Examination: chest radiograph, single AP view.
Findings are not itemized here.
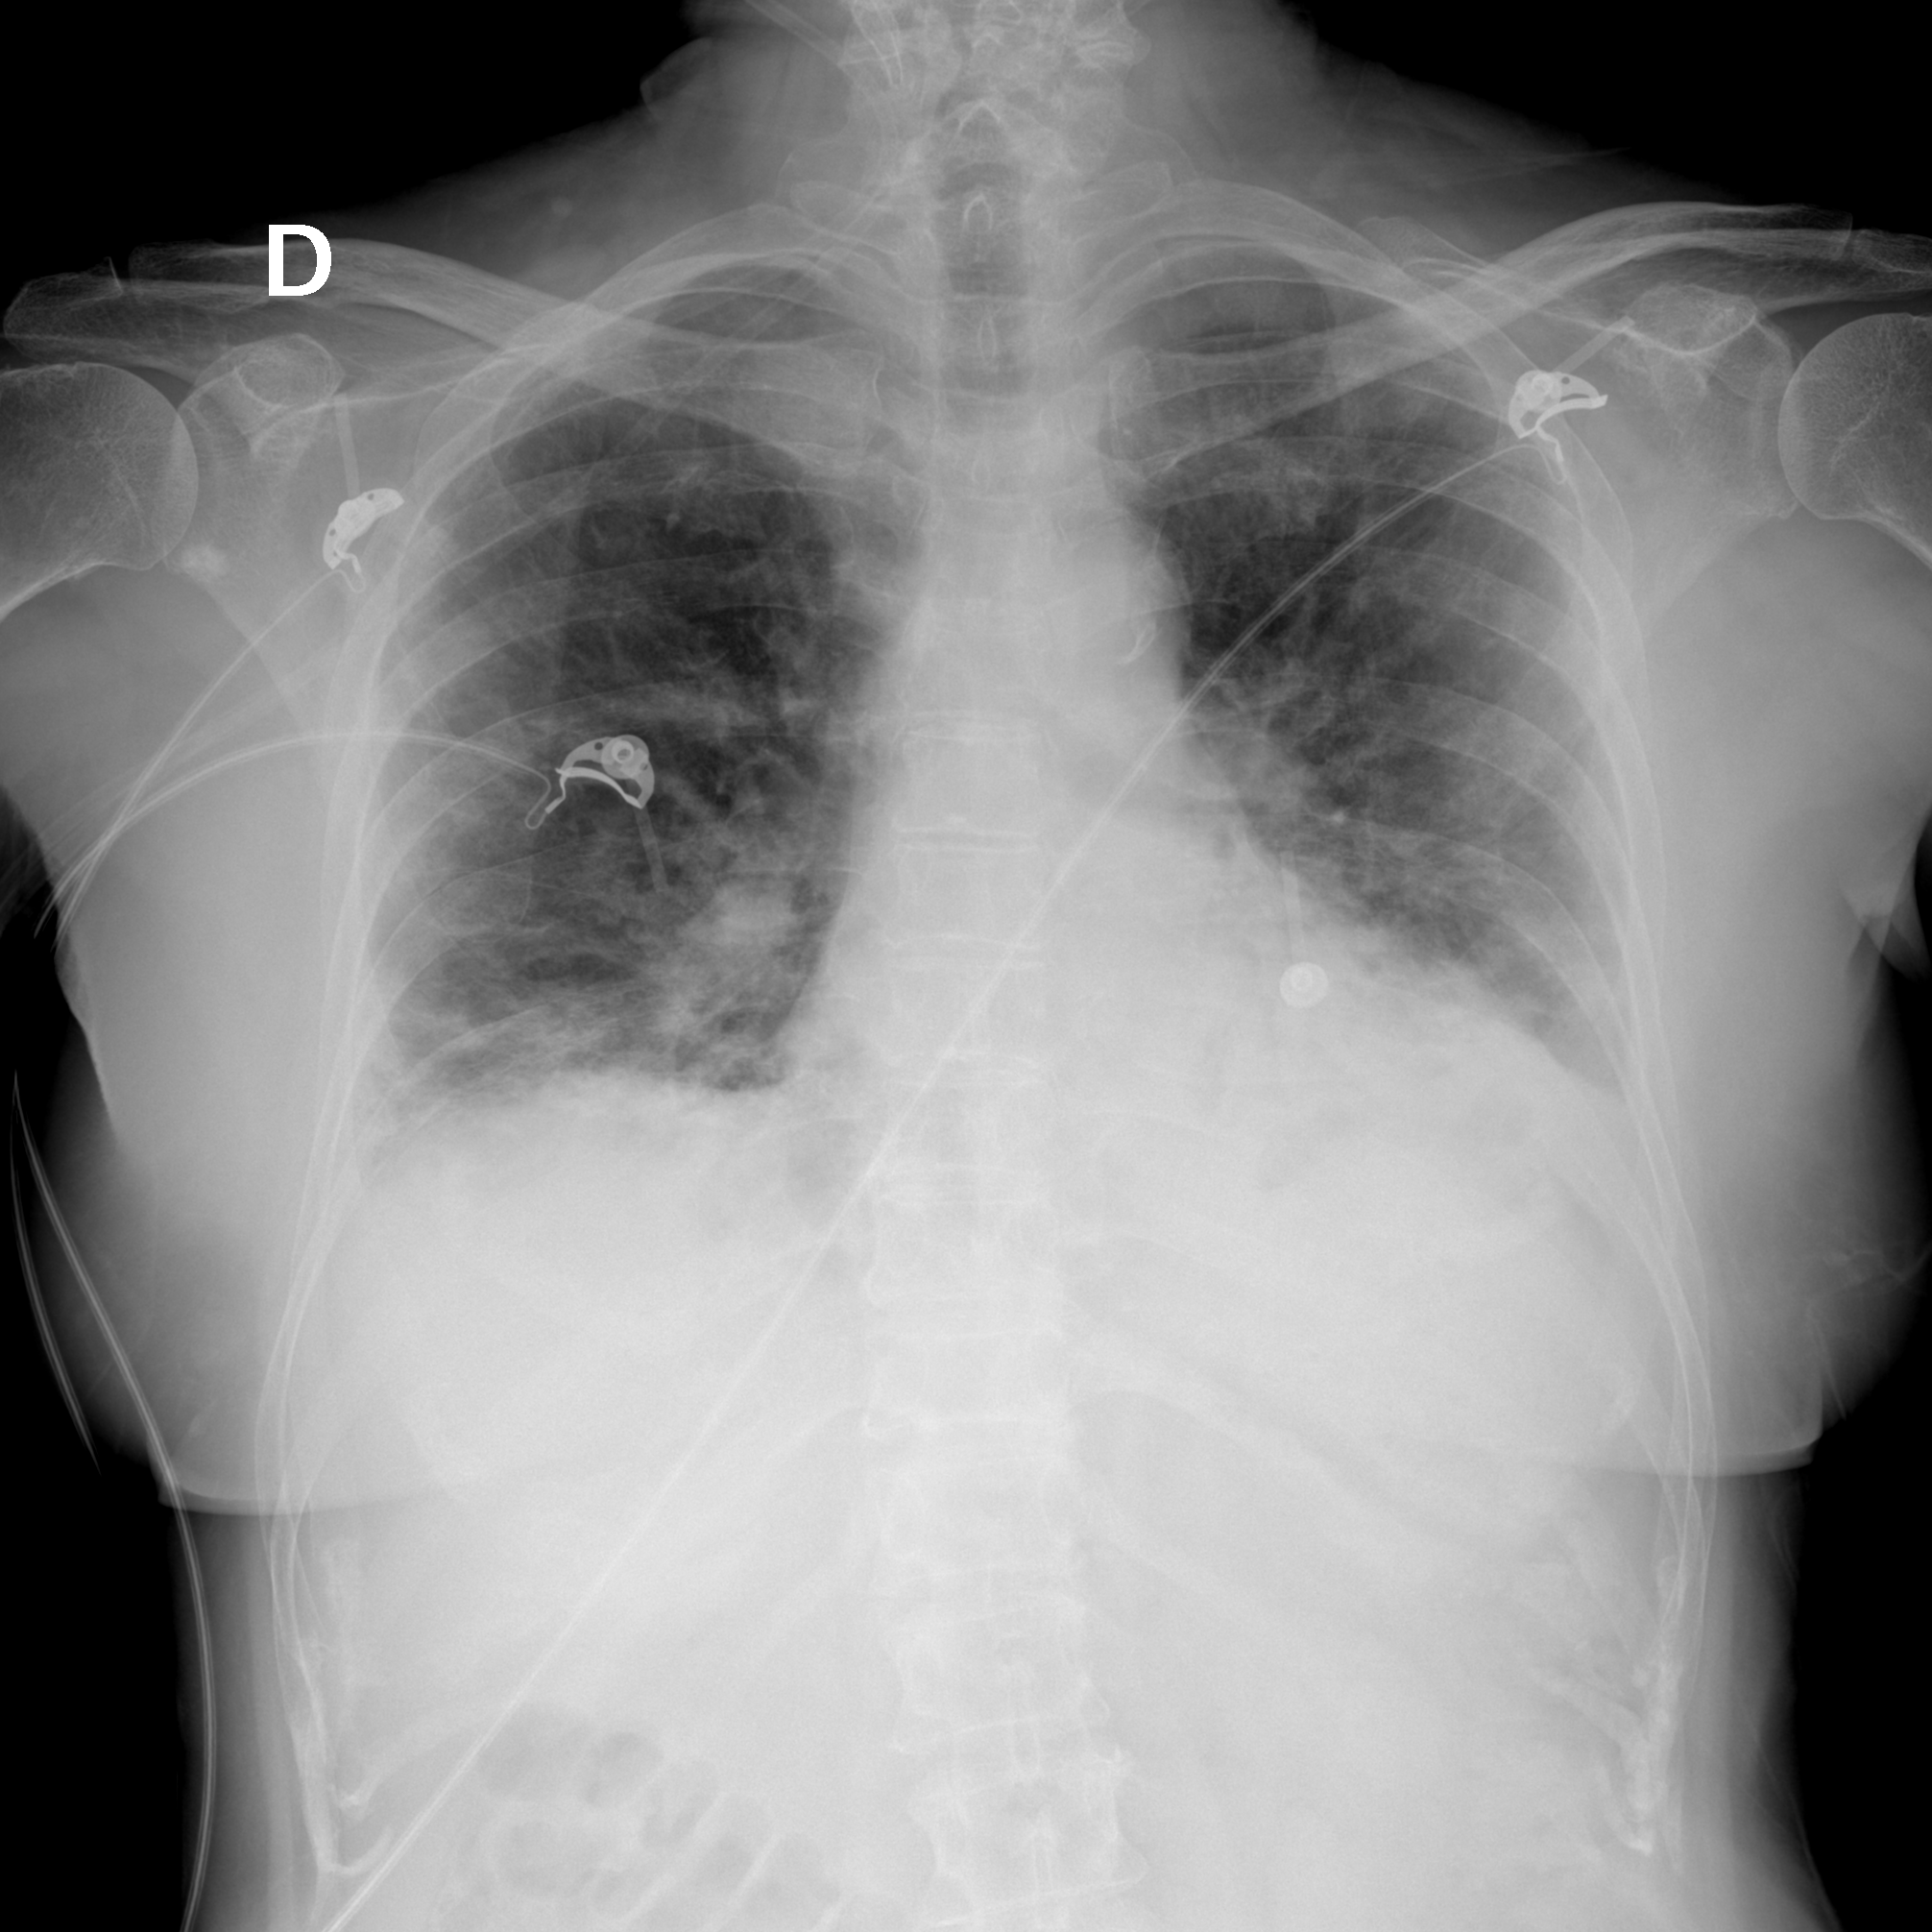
{"sars_cov_2_swab": "positive (virus detected)"}